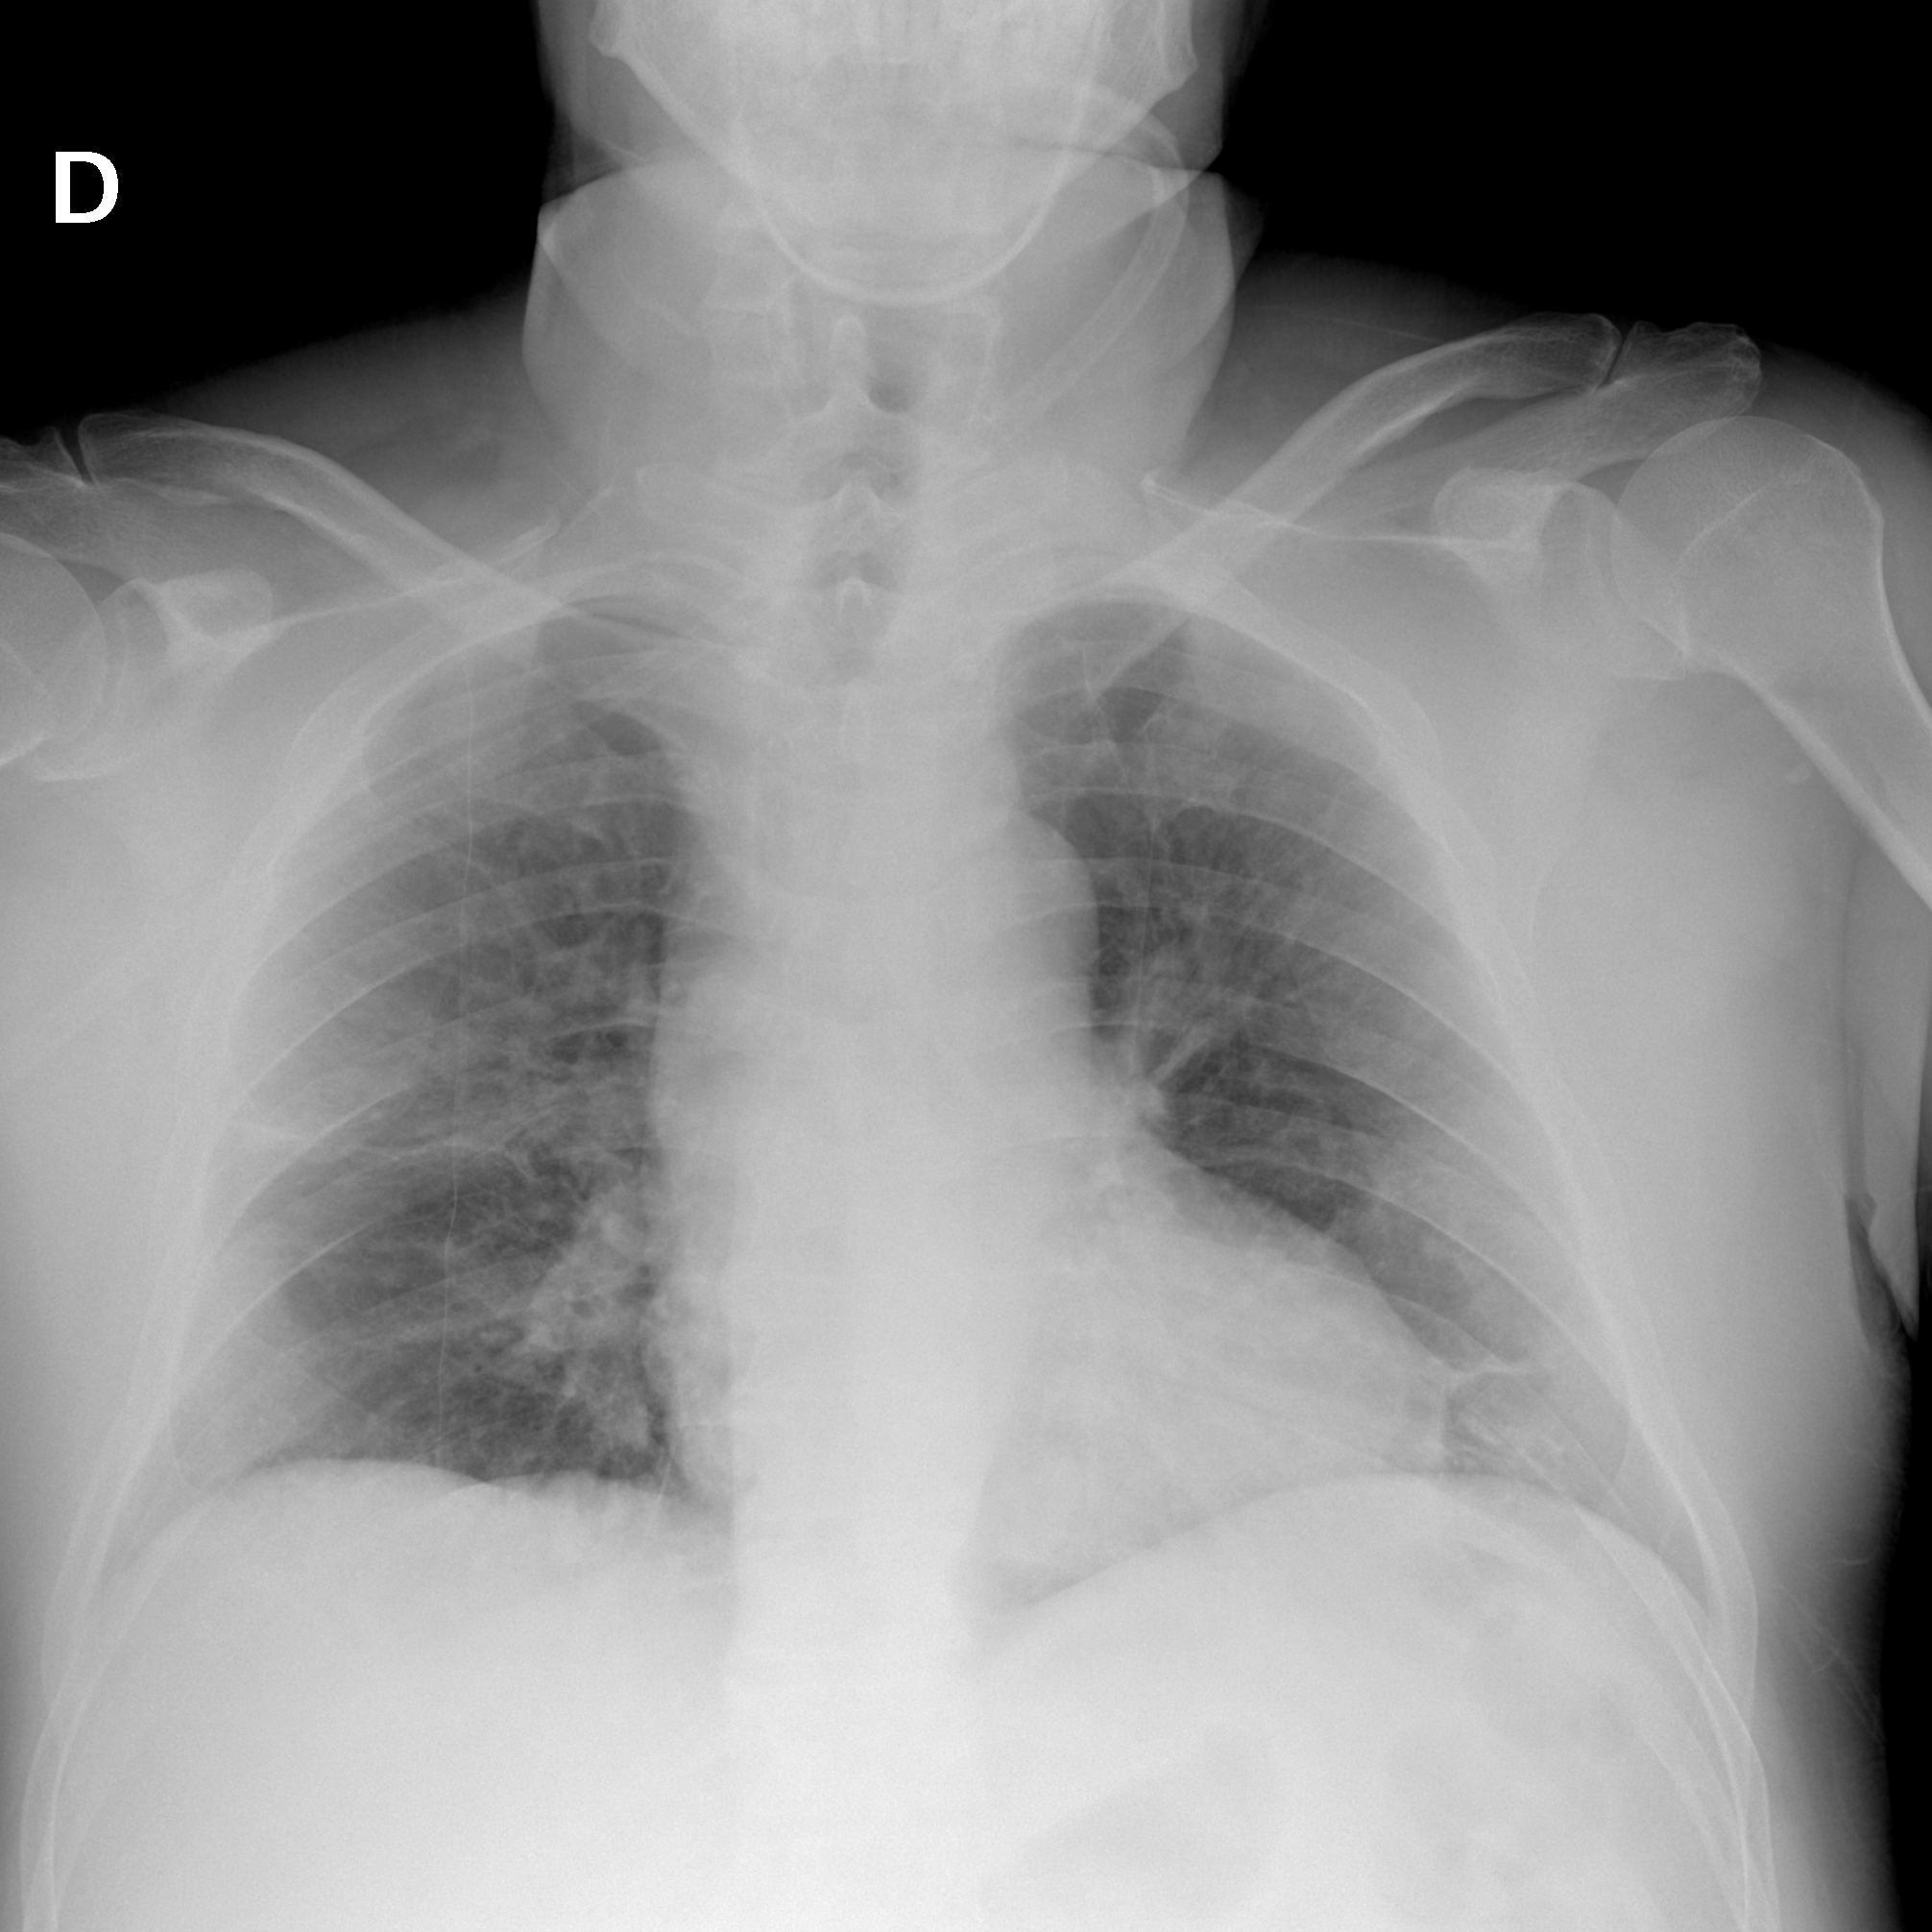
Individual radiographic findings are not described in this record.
Study: chest X-ray
View: AP
SARS-CoV-2 swab result: positive (virus detected)